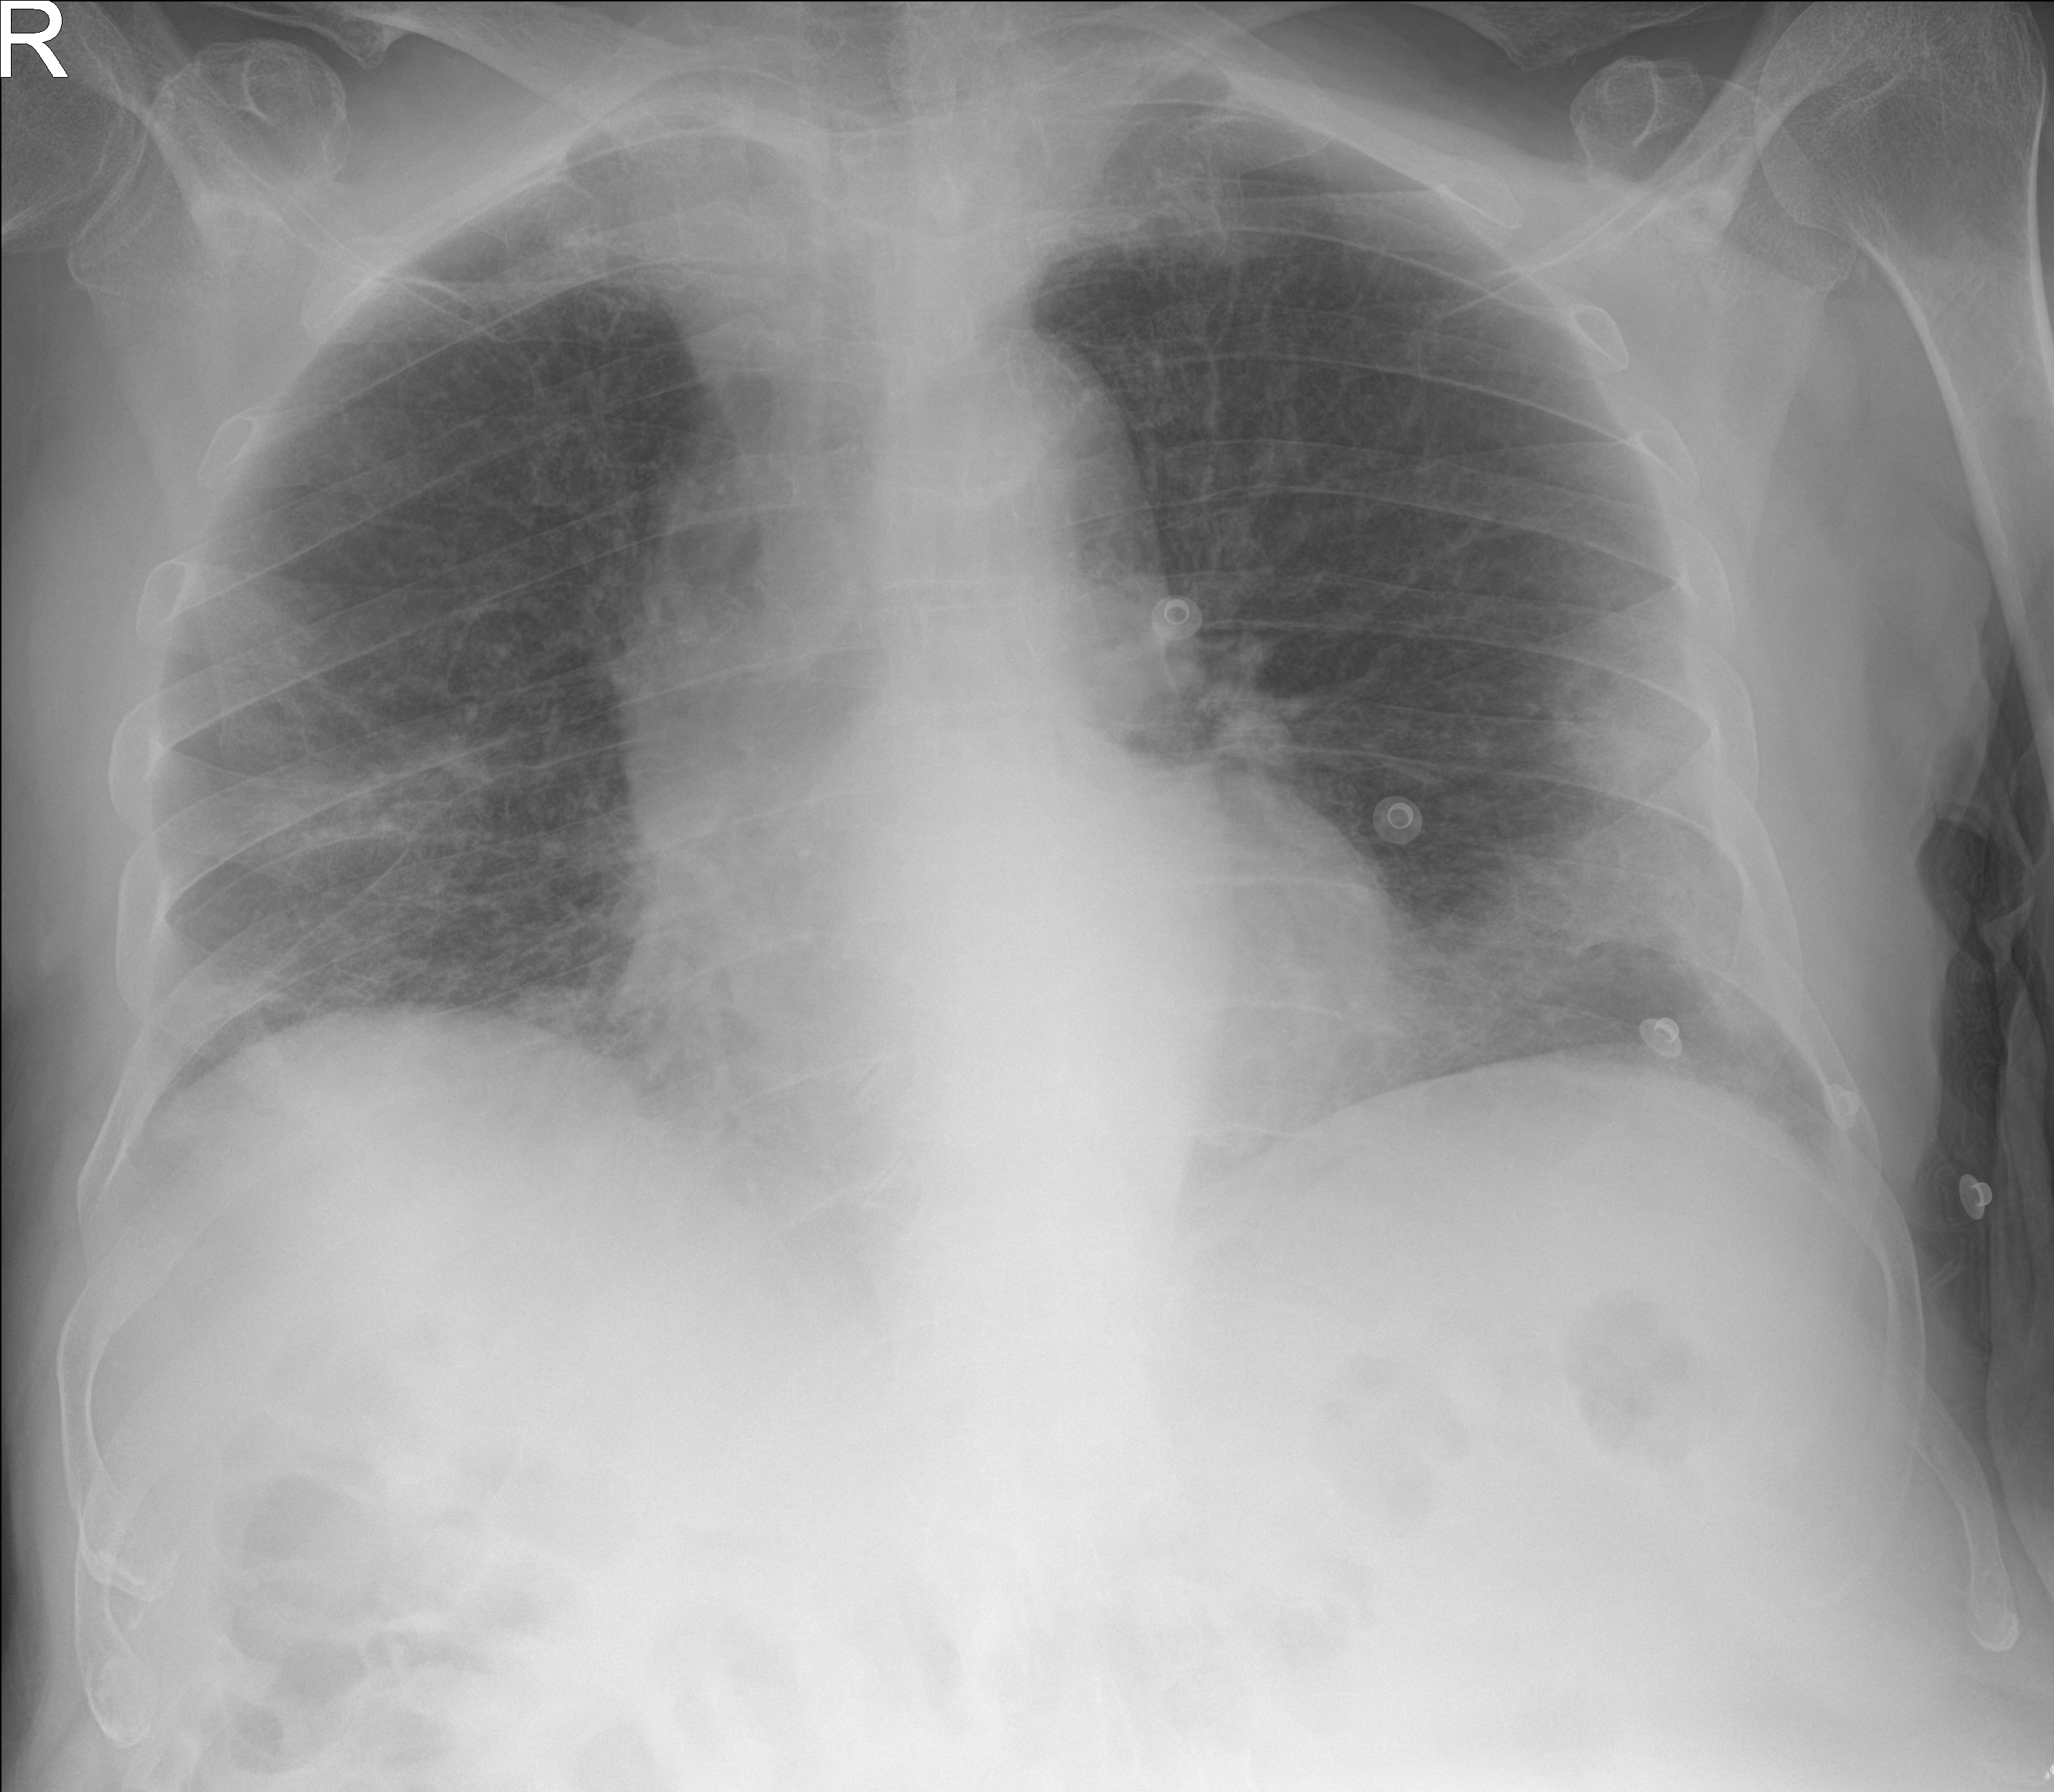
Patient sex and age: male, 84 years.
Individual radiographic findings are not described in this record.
Examination: chest radiograph, single anteroposterior (AP) view.
SARS-CoV-2 swab:
Positive.